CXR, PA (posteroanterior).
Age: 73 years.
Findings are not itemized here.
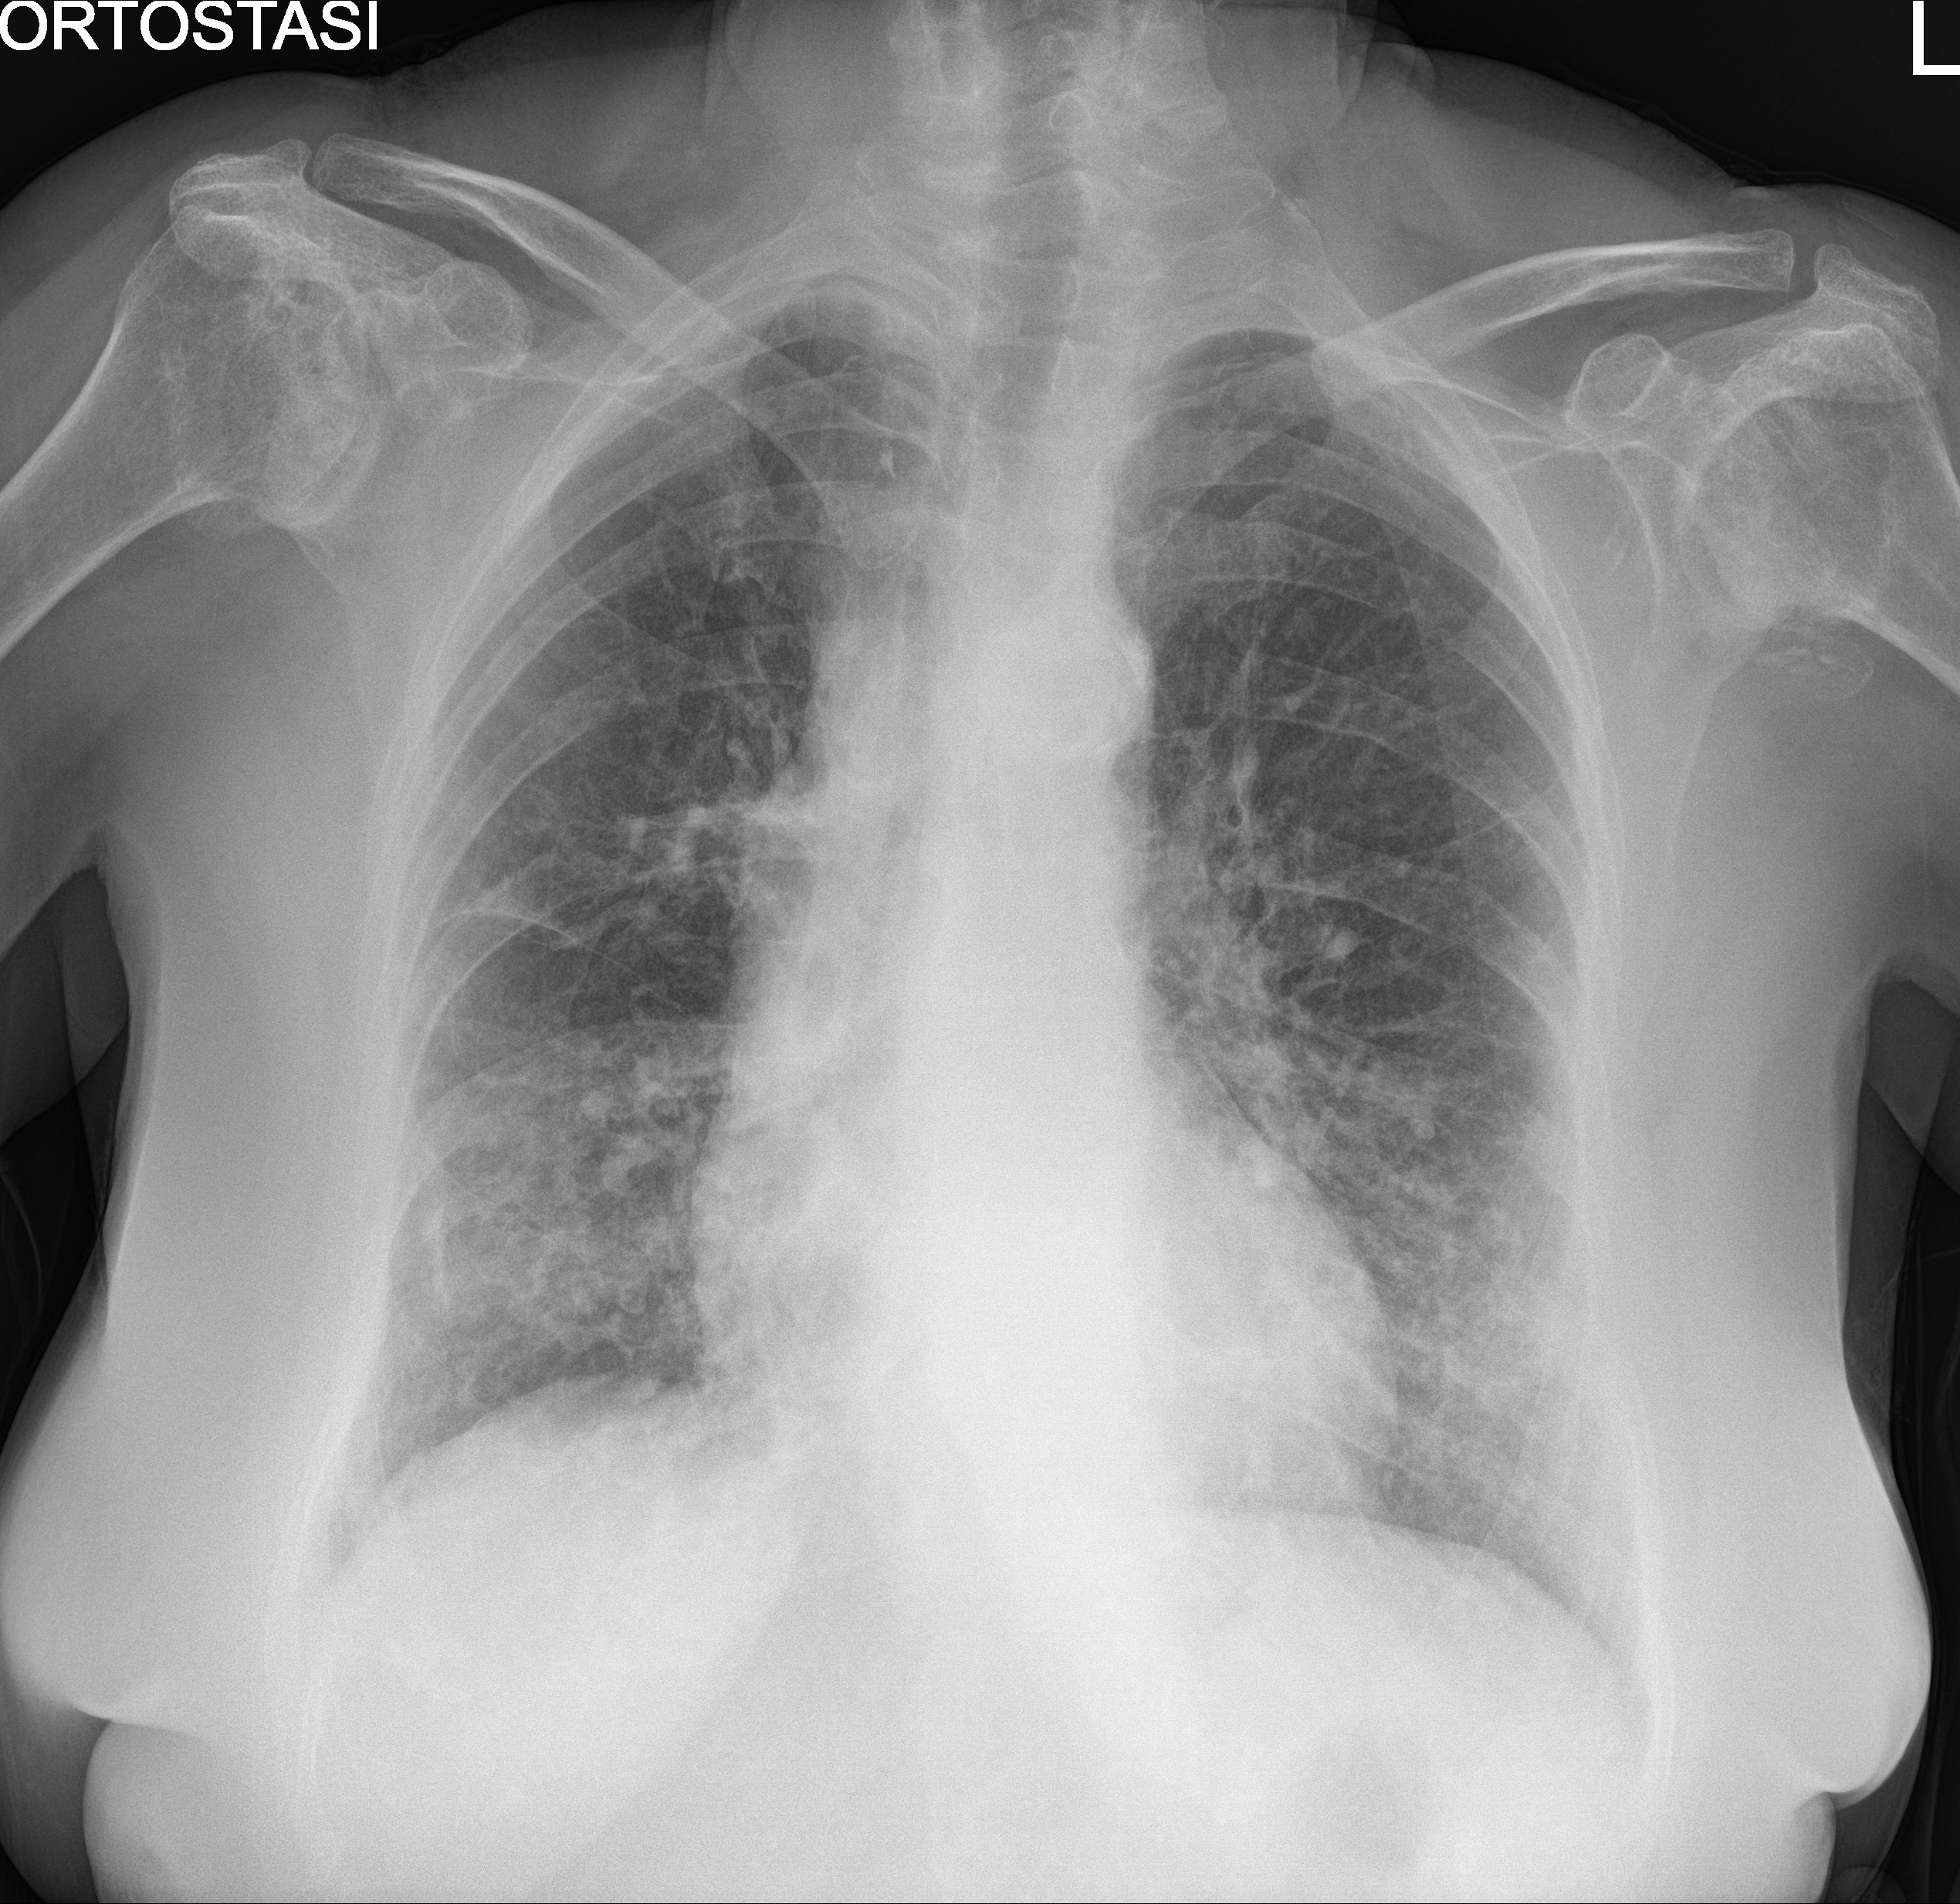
{"patient_sex": "female", "sars_cov_2_swab": "positive"}